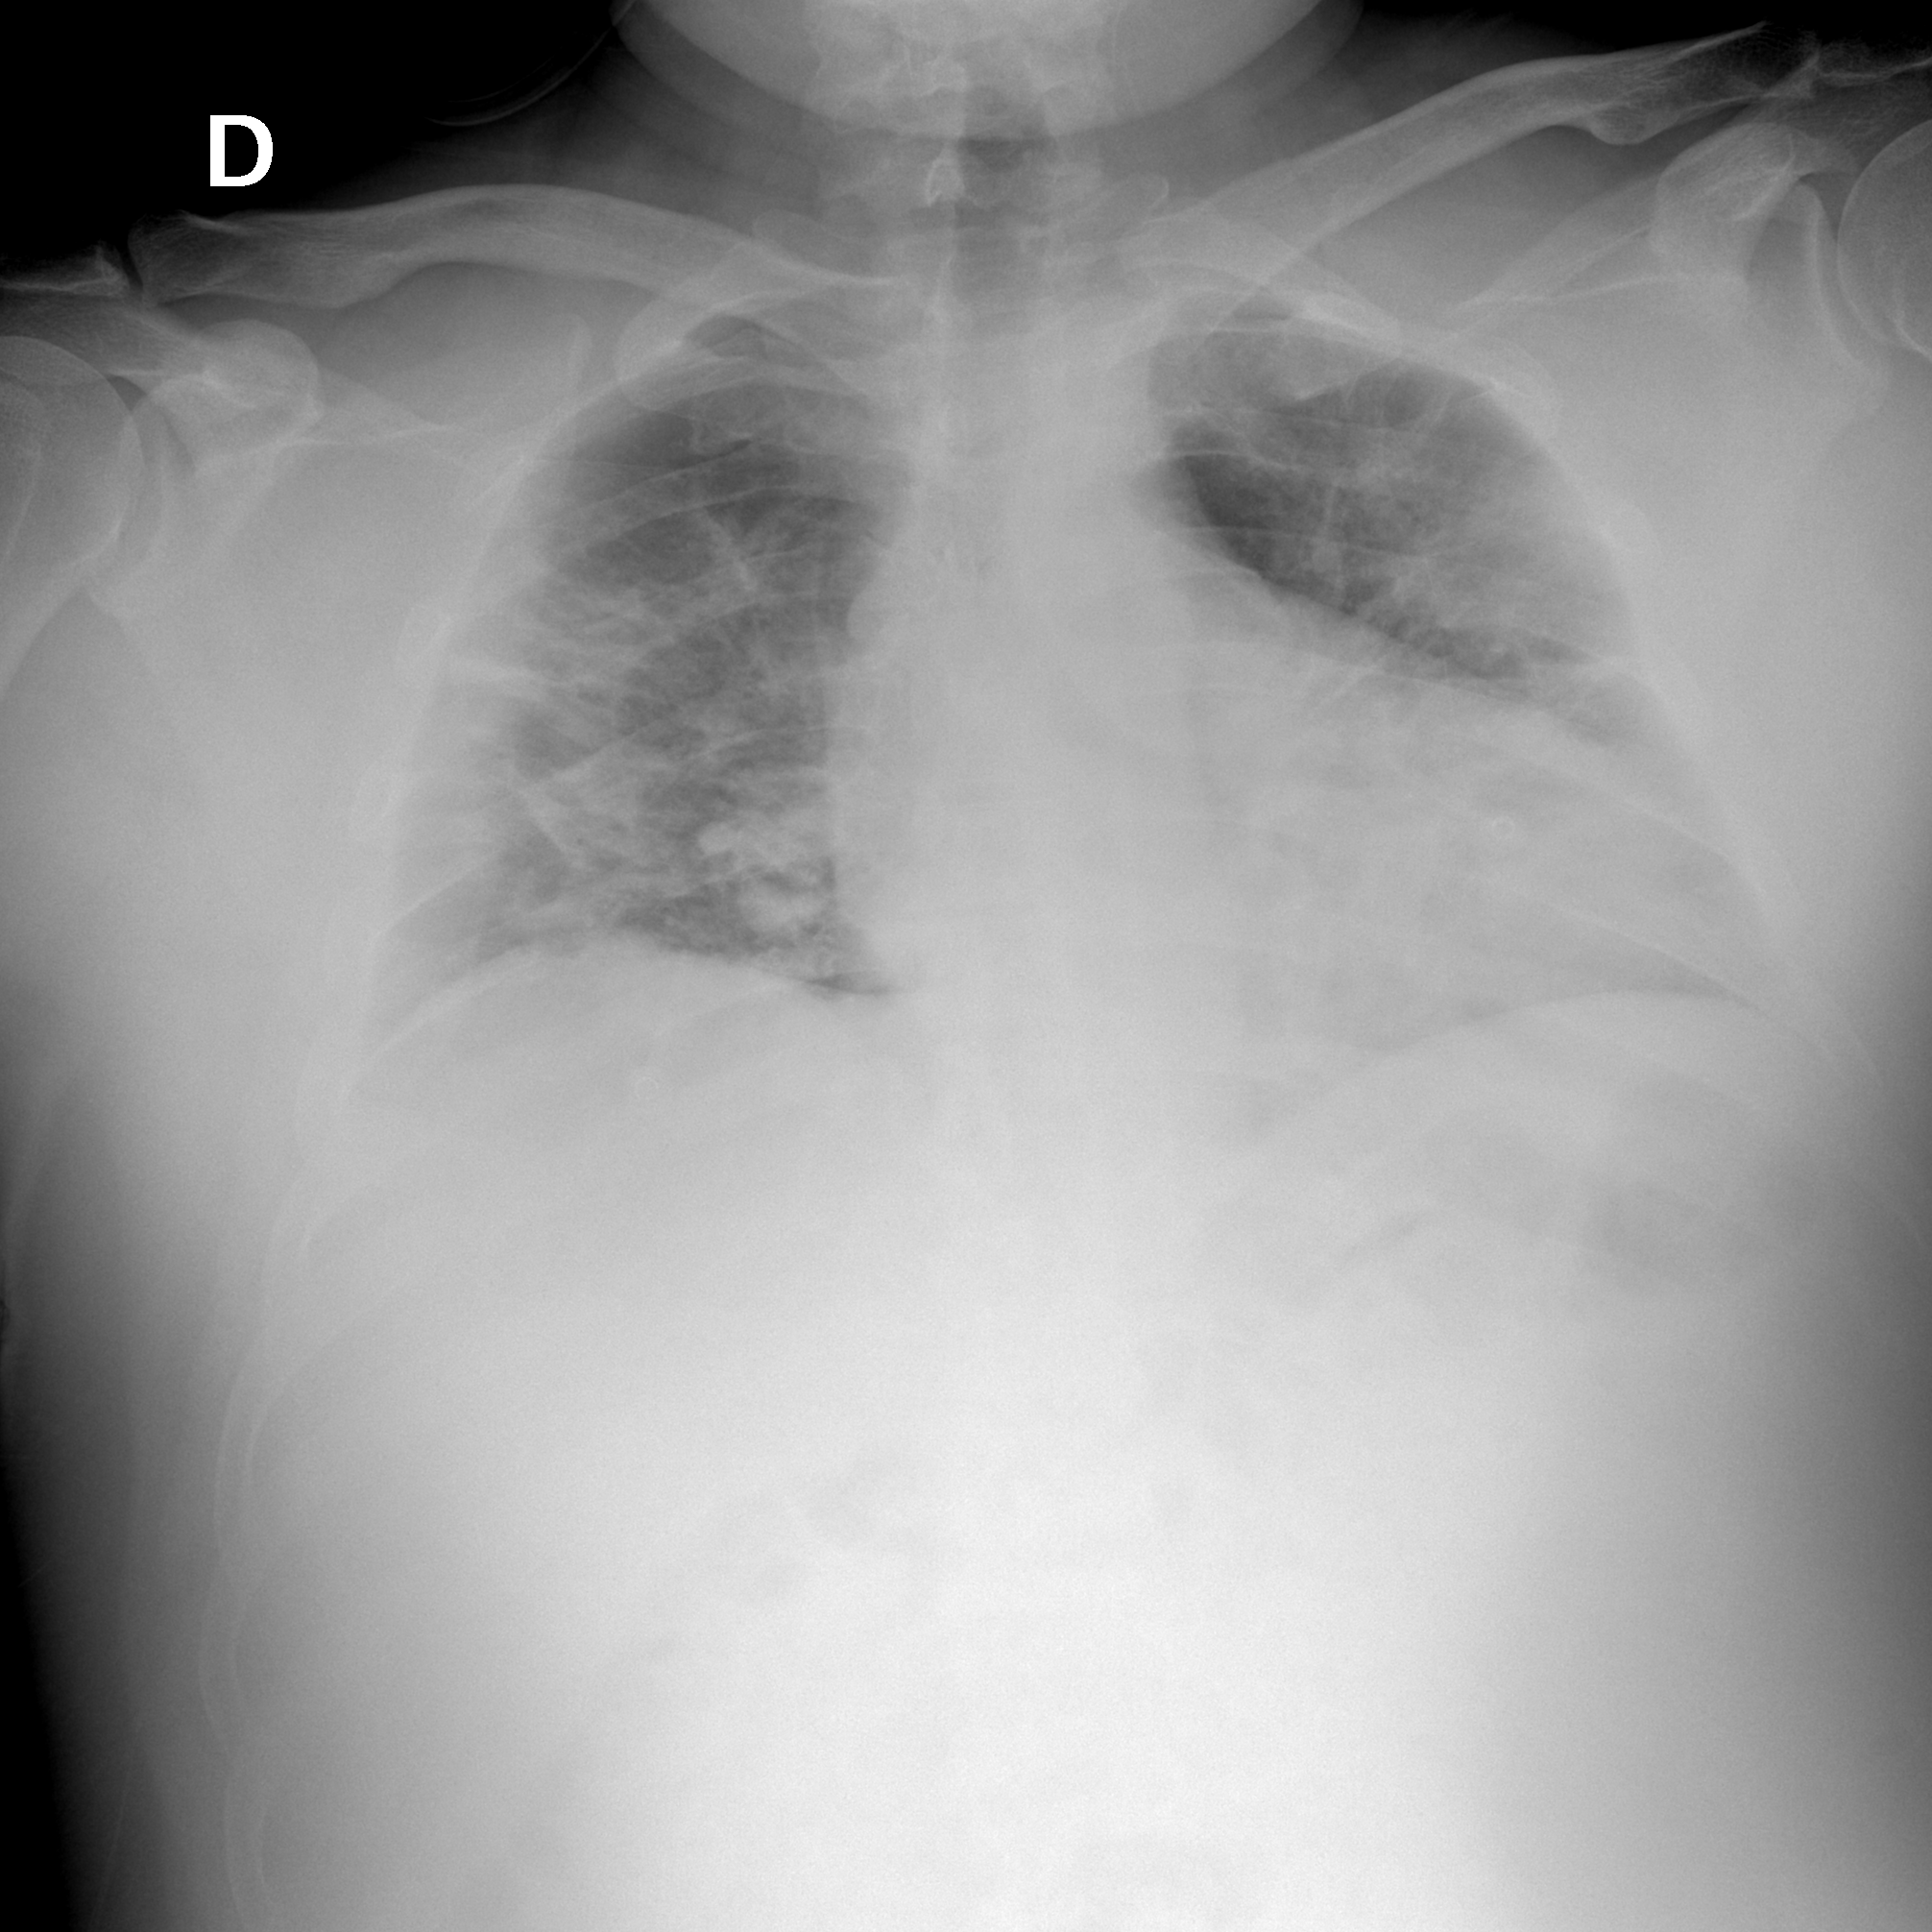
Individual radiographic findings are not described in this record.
Chest X-ray, AP (anteroposterior) projection.
SARS-CoV-2 swab:
Positive.